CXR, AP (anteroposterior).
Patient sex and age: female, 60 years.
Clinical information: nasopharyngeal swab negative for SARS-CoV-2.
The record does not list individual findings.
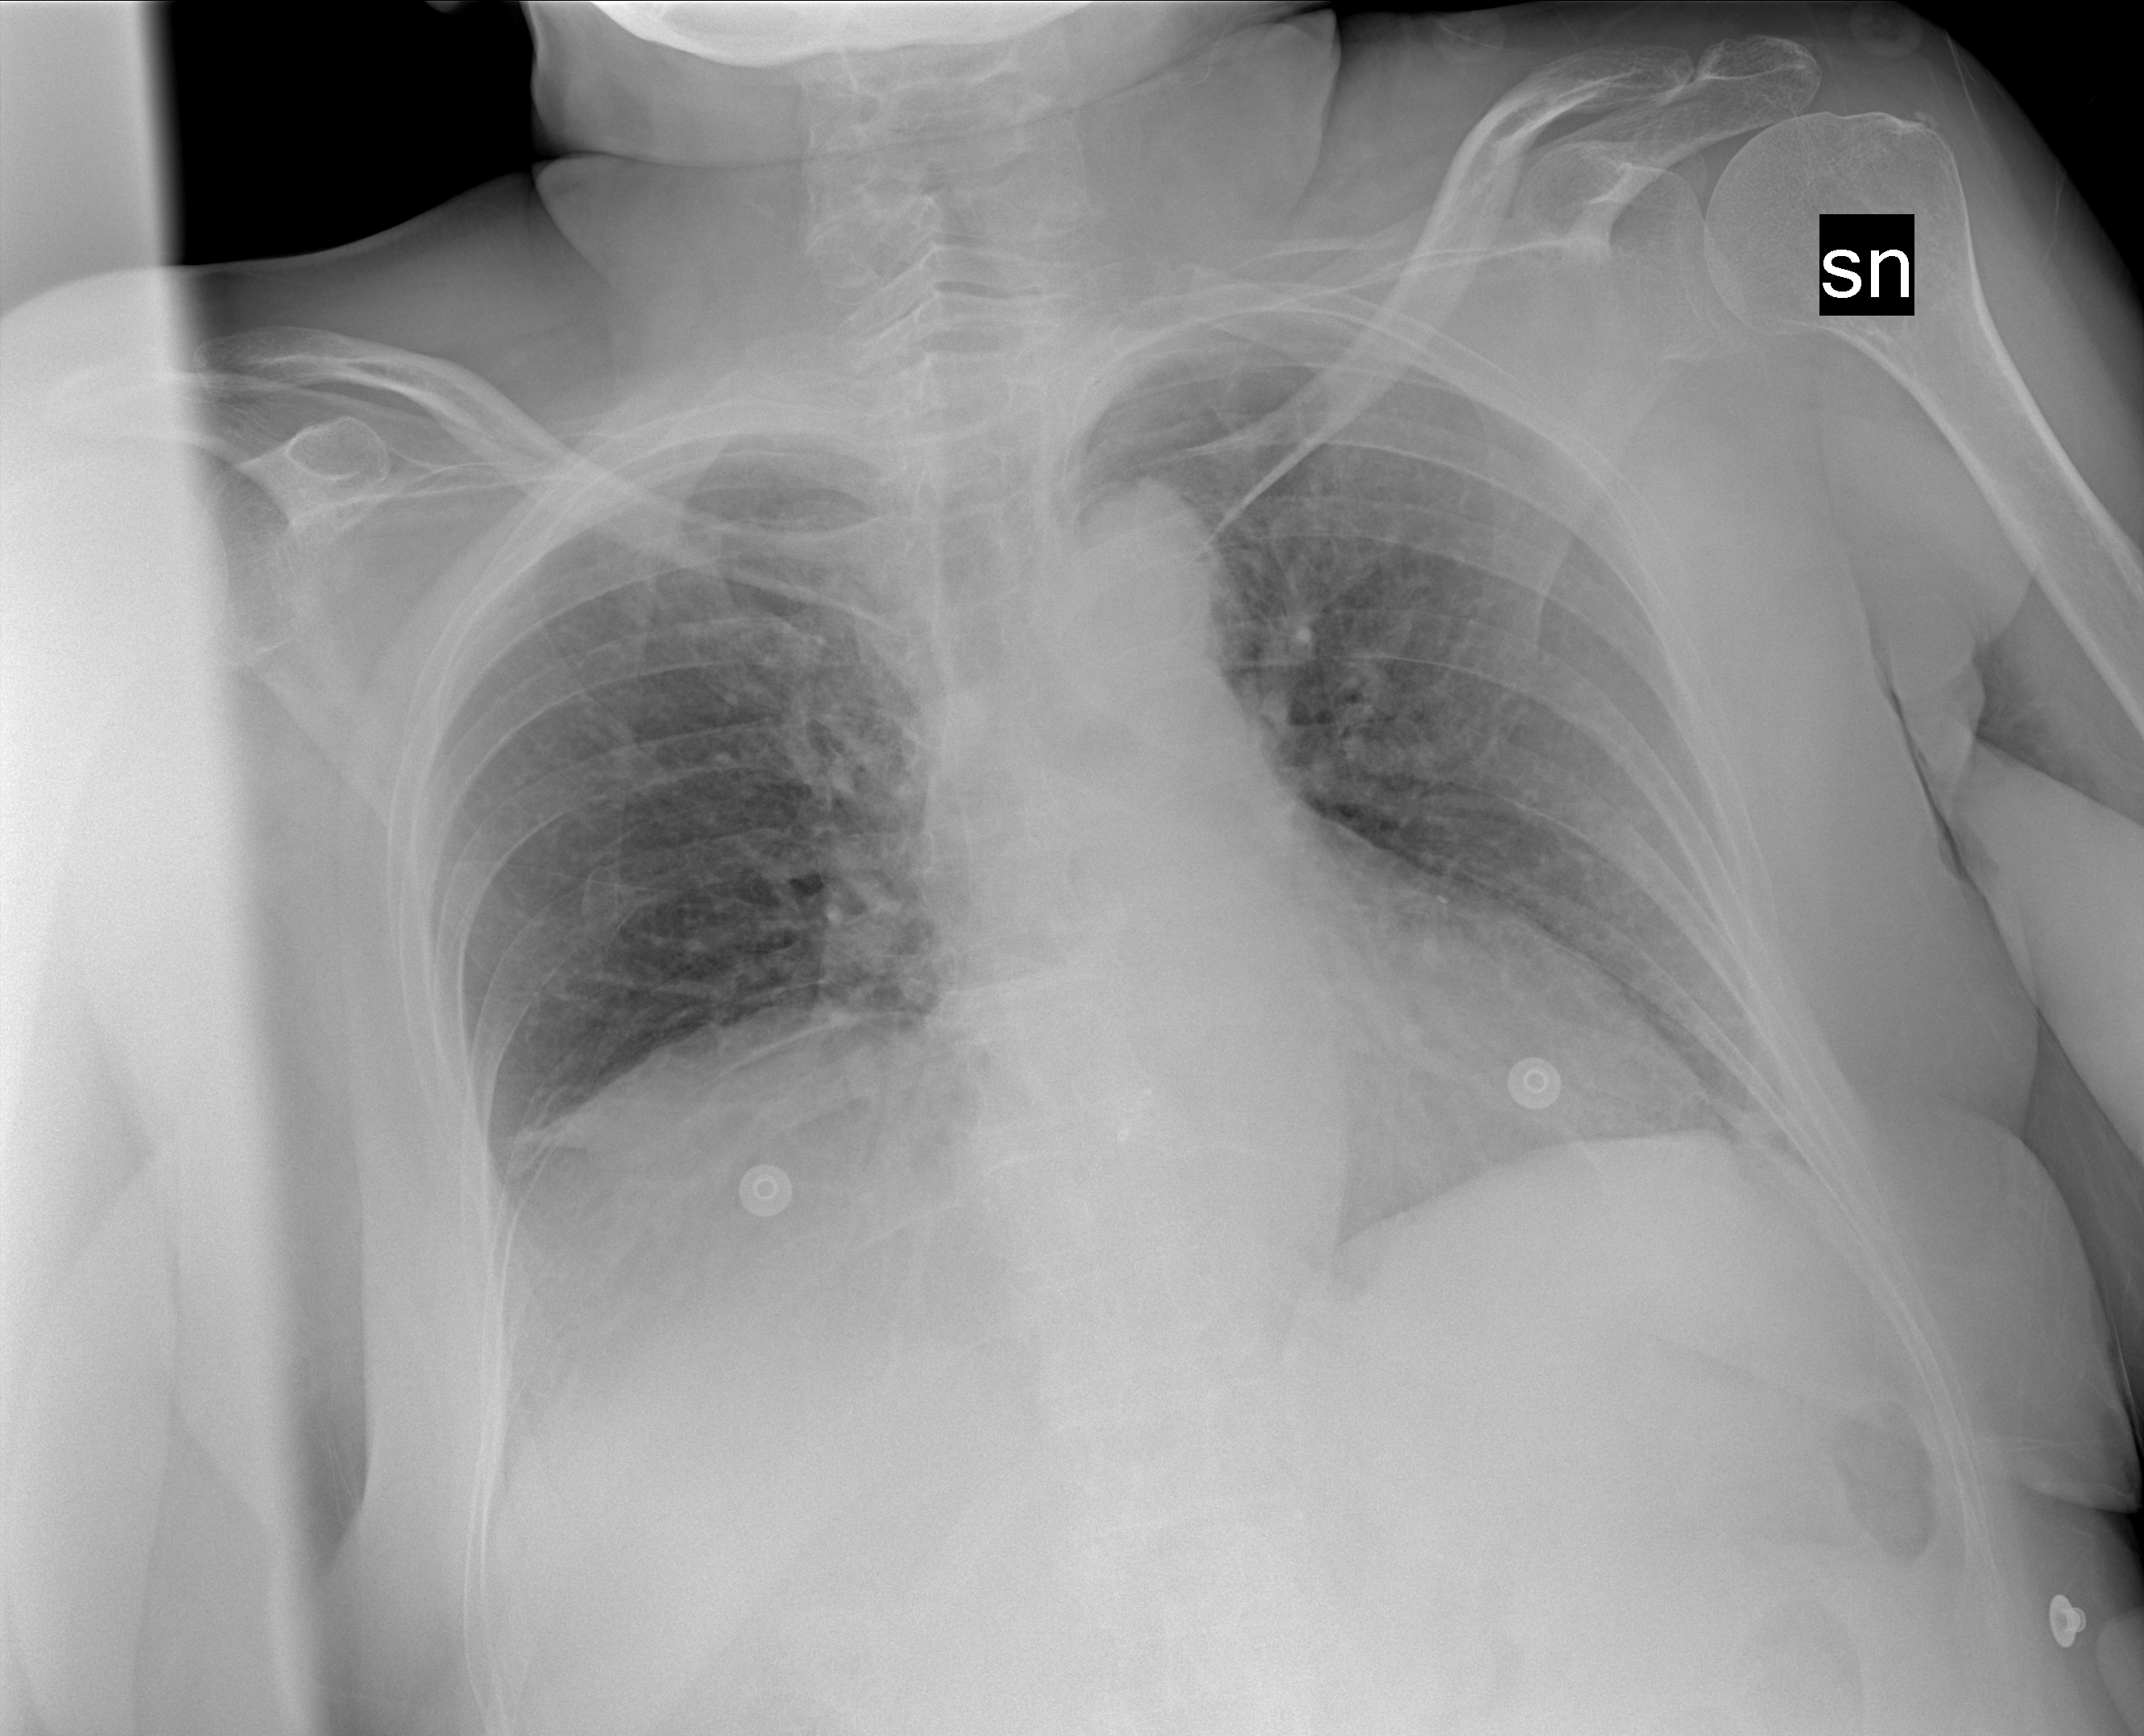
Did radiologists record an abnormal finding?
Yes. The examination was labelled abnormal by radiologists.